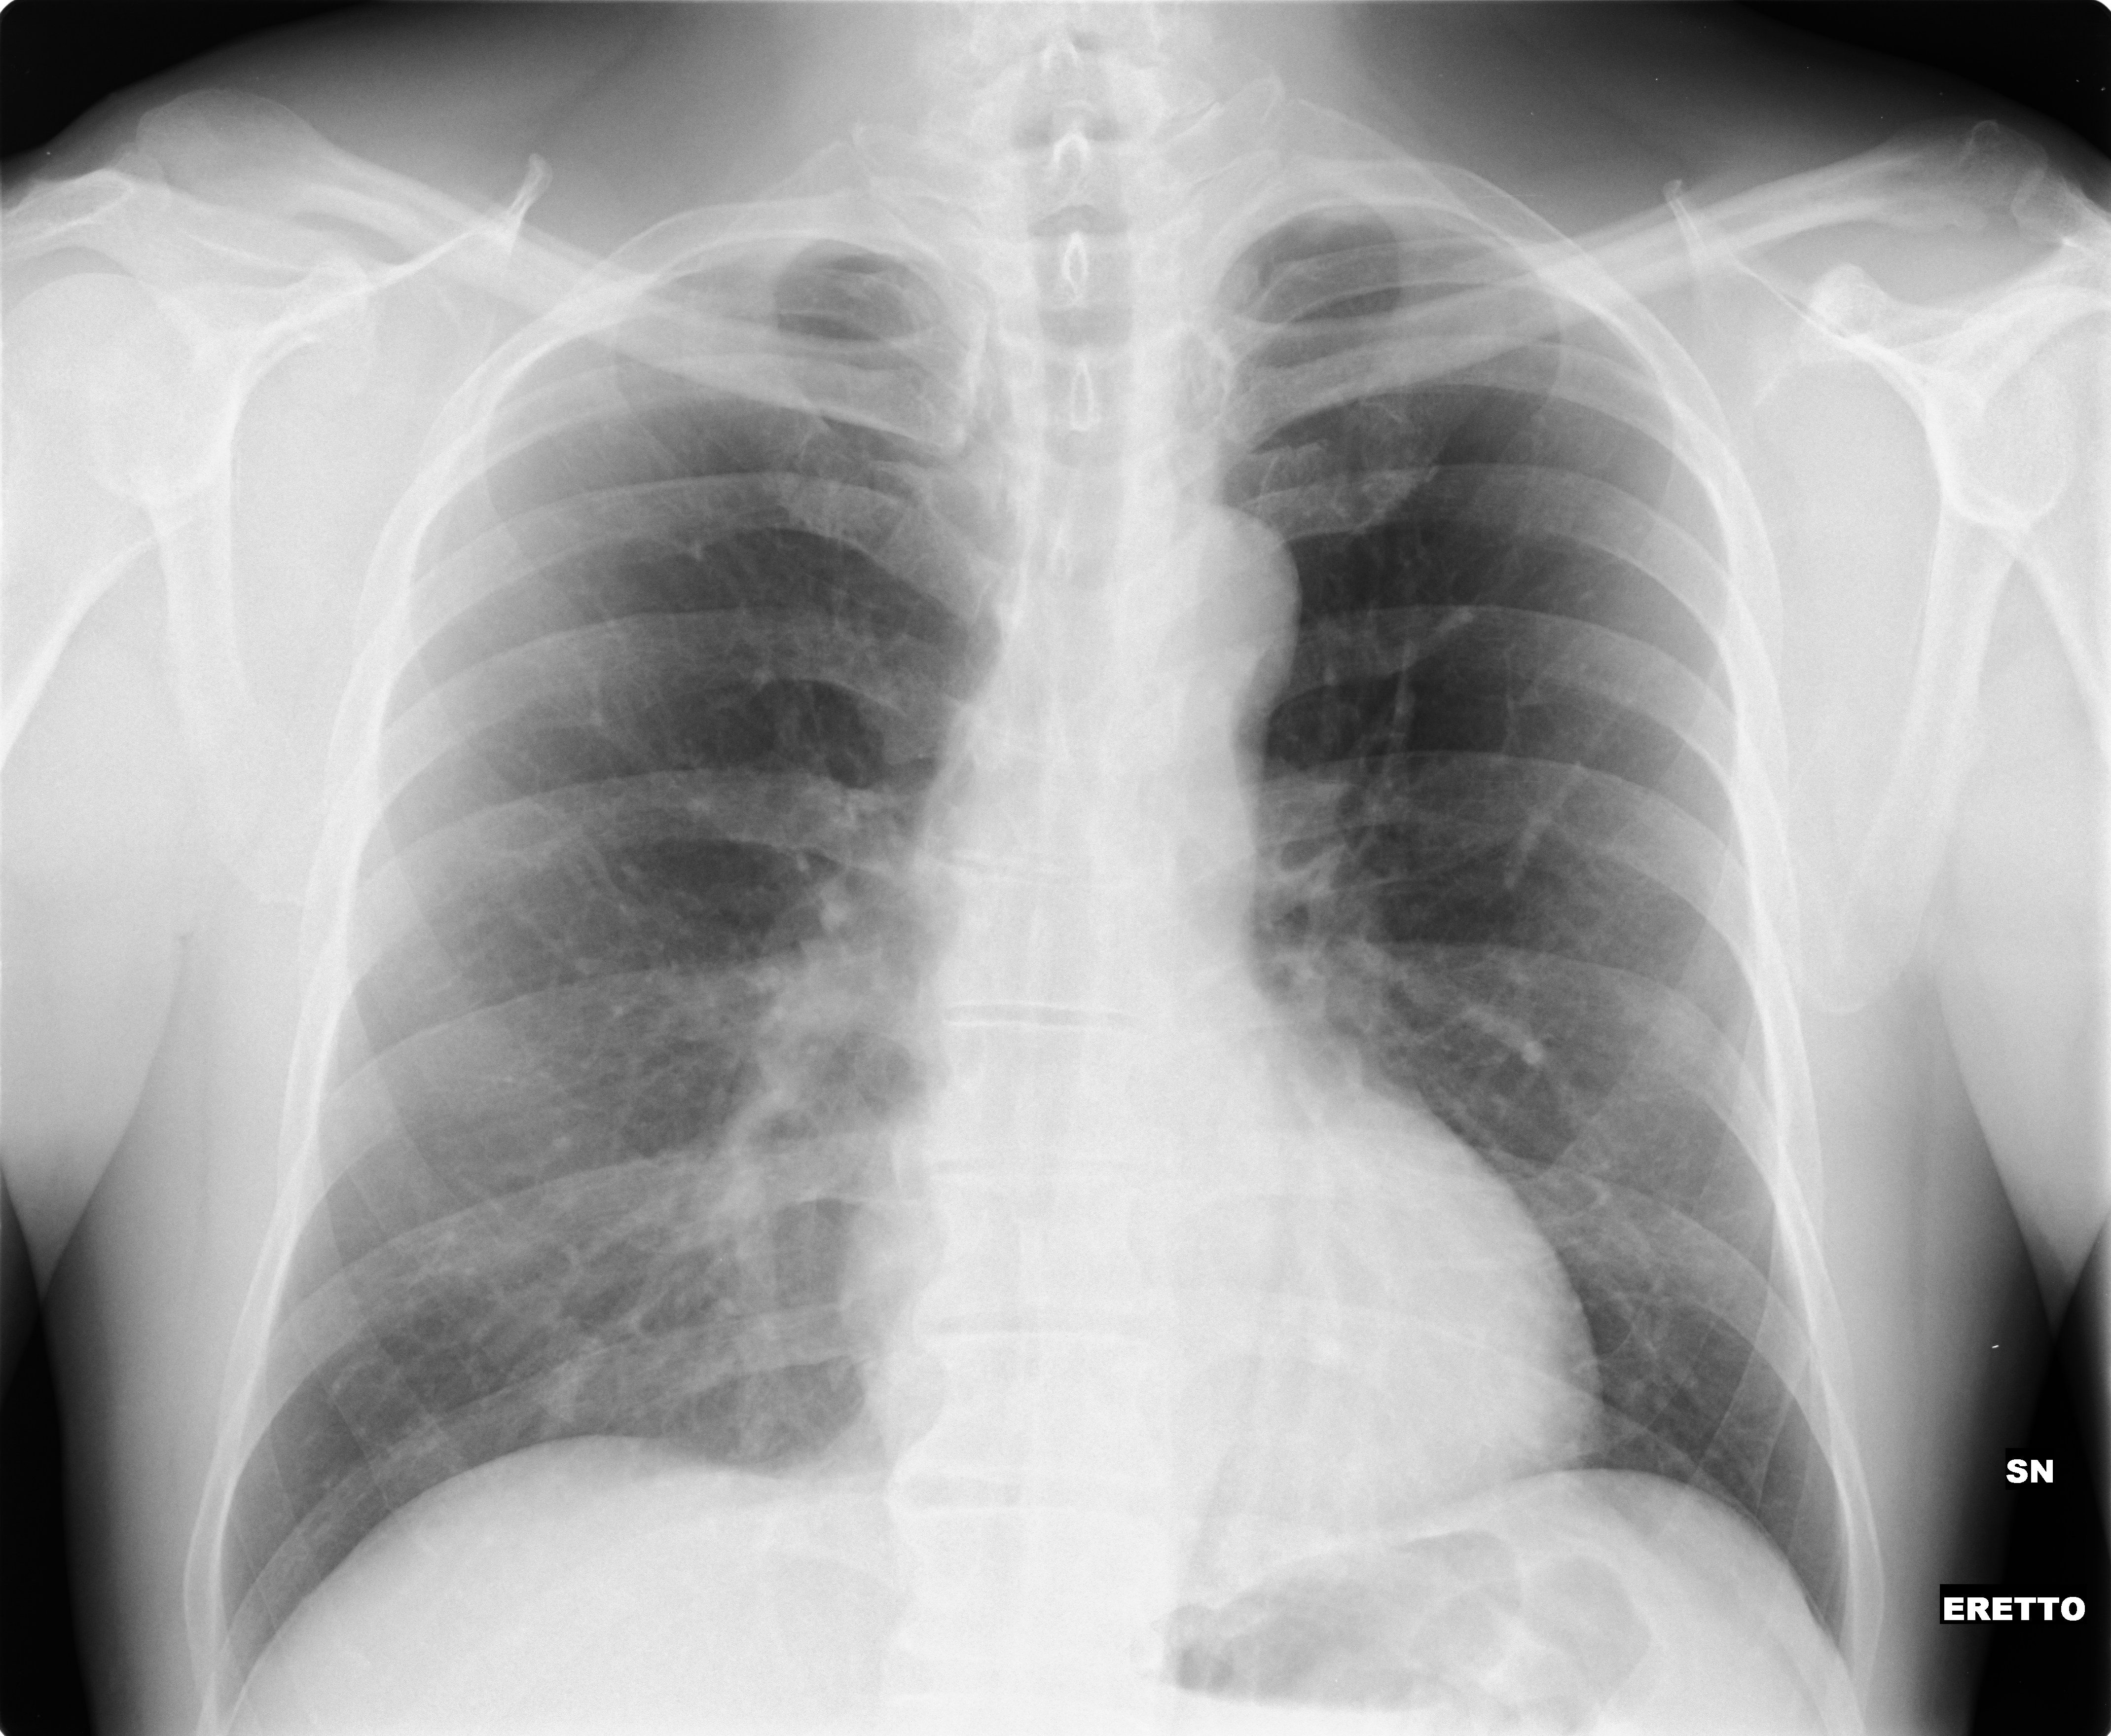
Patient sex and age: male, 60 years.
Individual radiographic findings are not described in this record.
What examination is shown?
Chest radiograph.
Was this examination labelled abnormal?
No. Radiologists classed the examination as showing no apparent lung pathology.
The nasopharyngeal swab was positive for SARS-CoV-2.